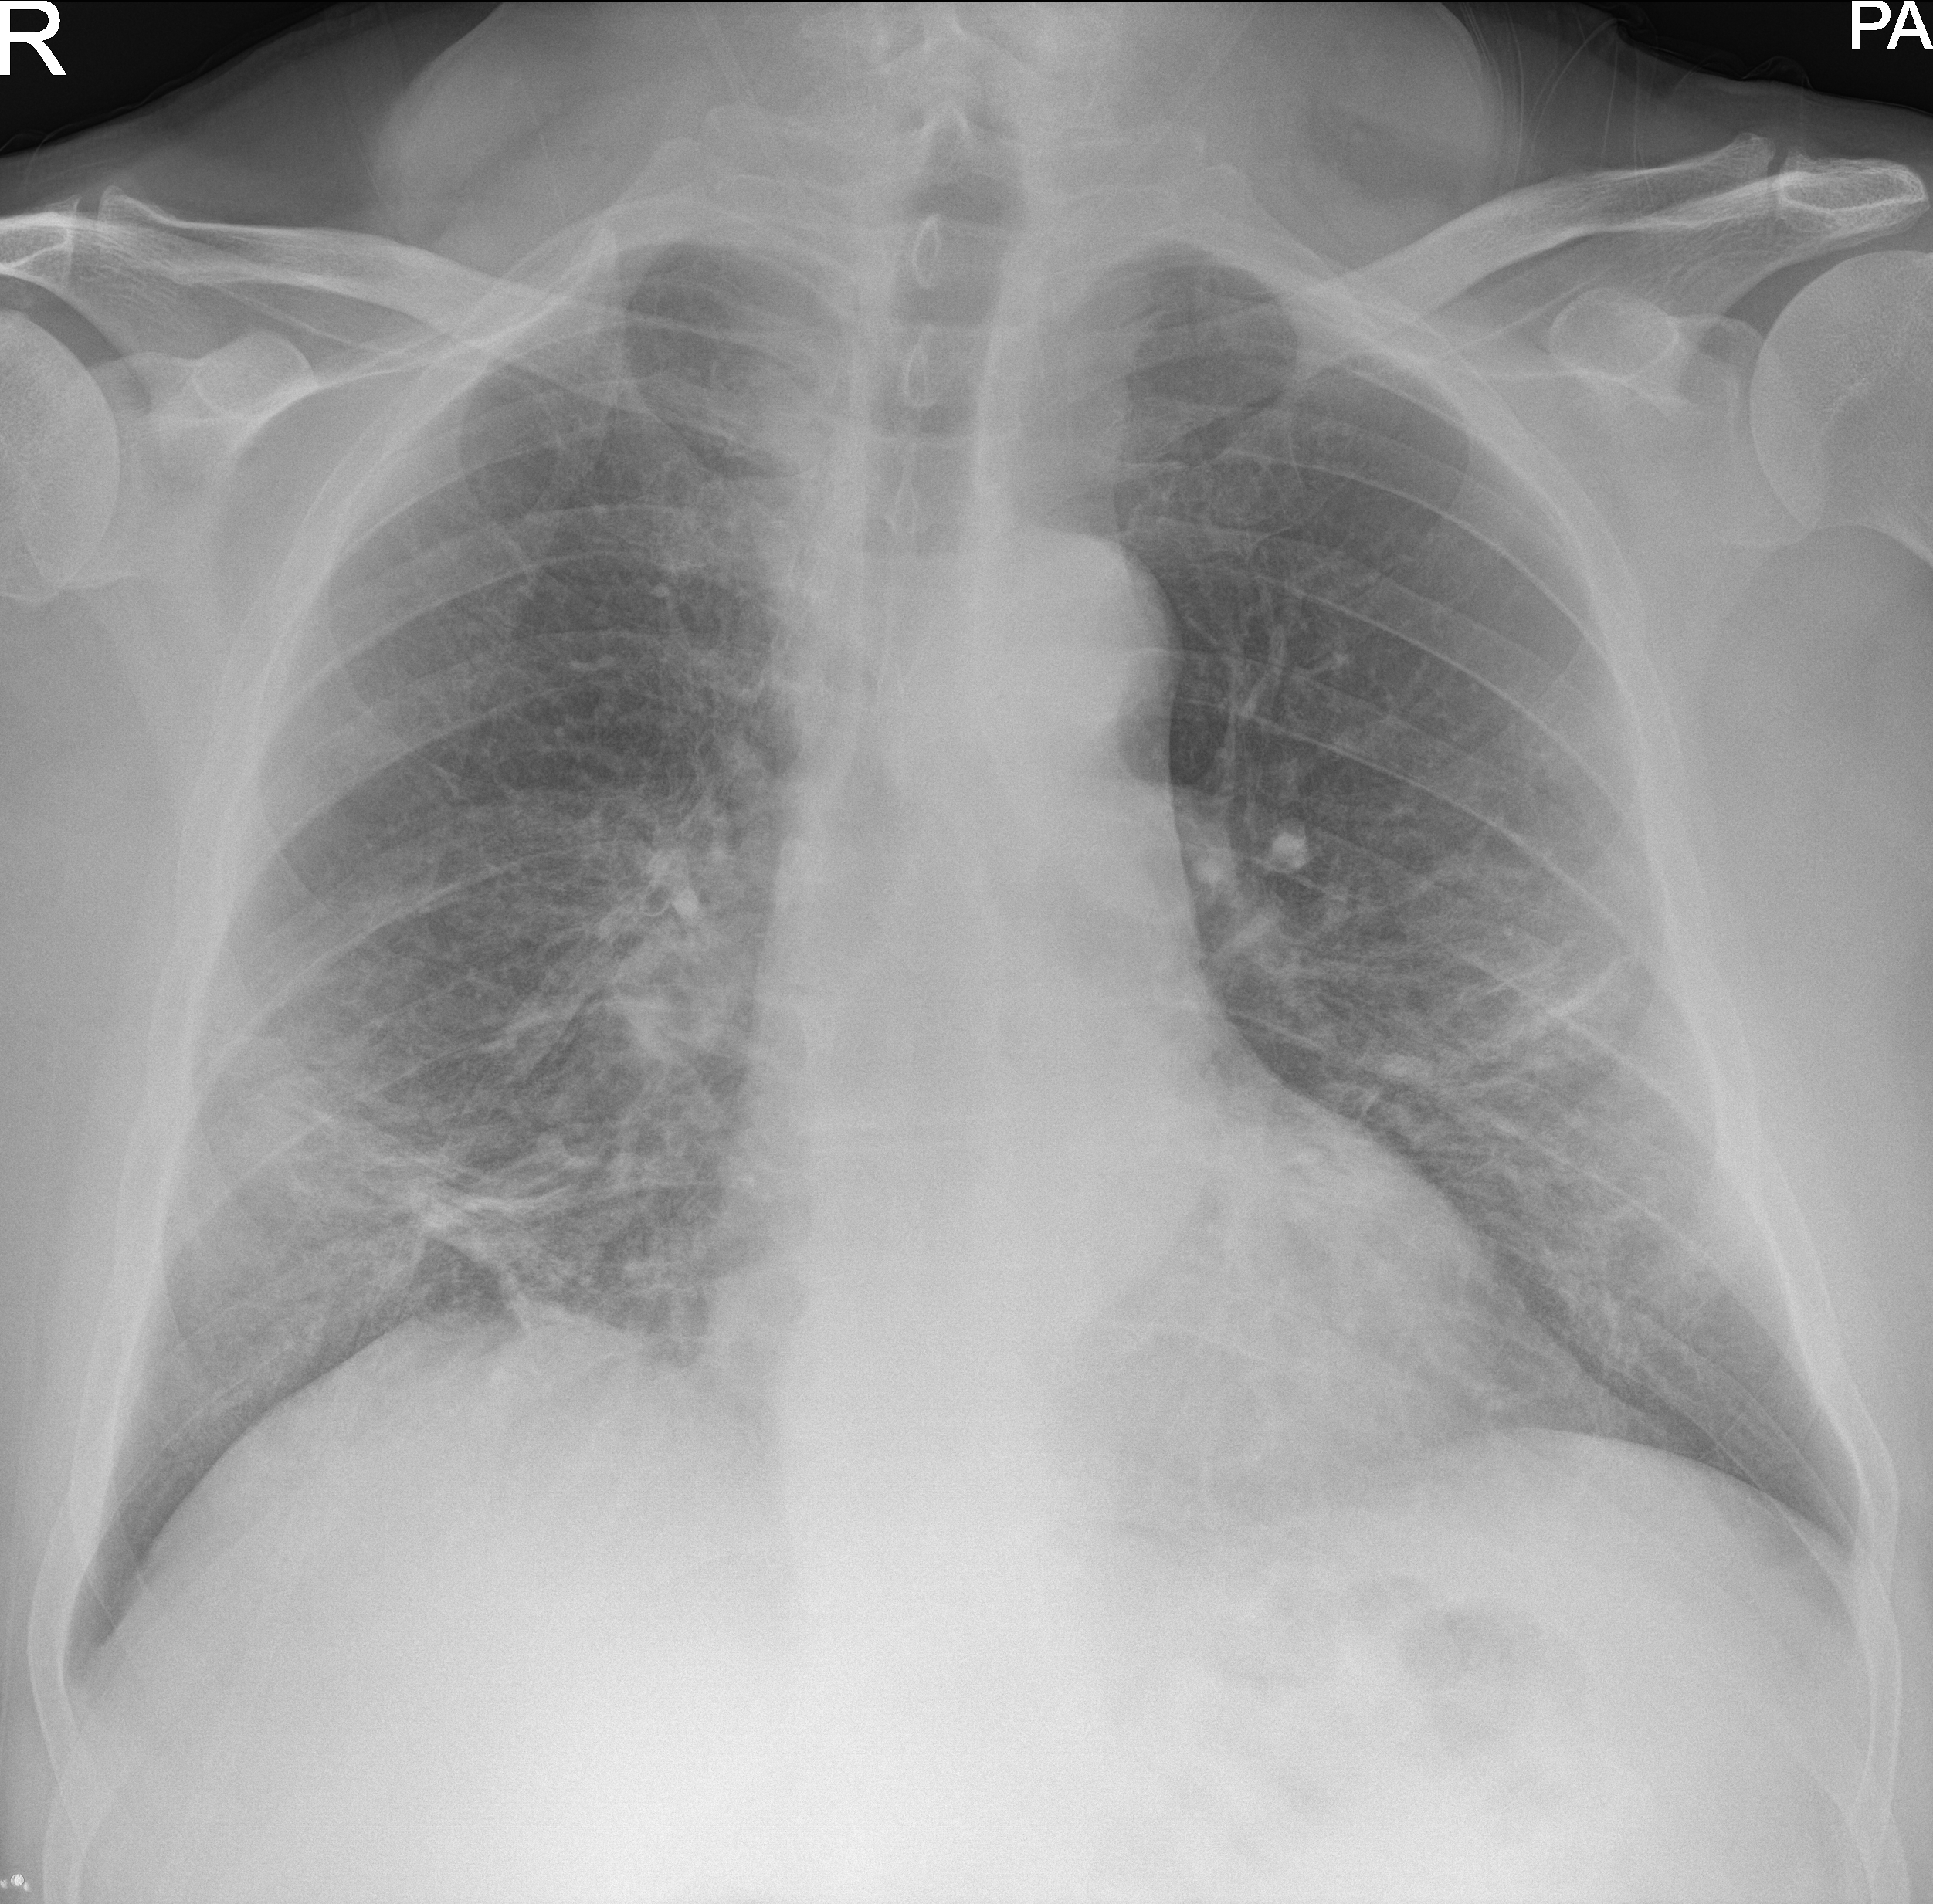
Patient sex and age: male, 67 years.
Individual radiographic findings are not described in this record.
Chest X-ray, posteroanterior (PA) projection.
COVID-19 swab result:
Positive.